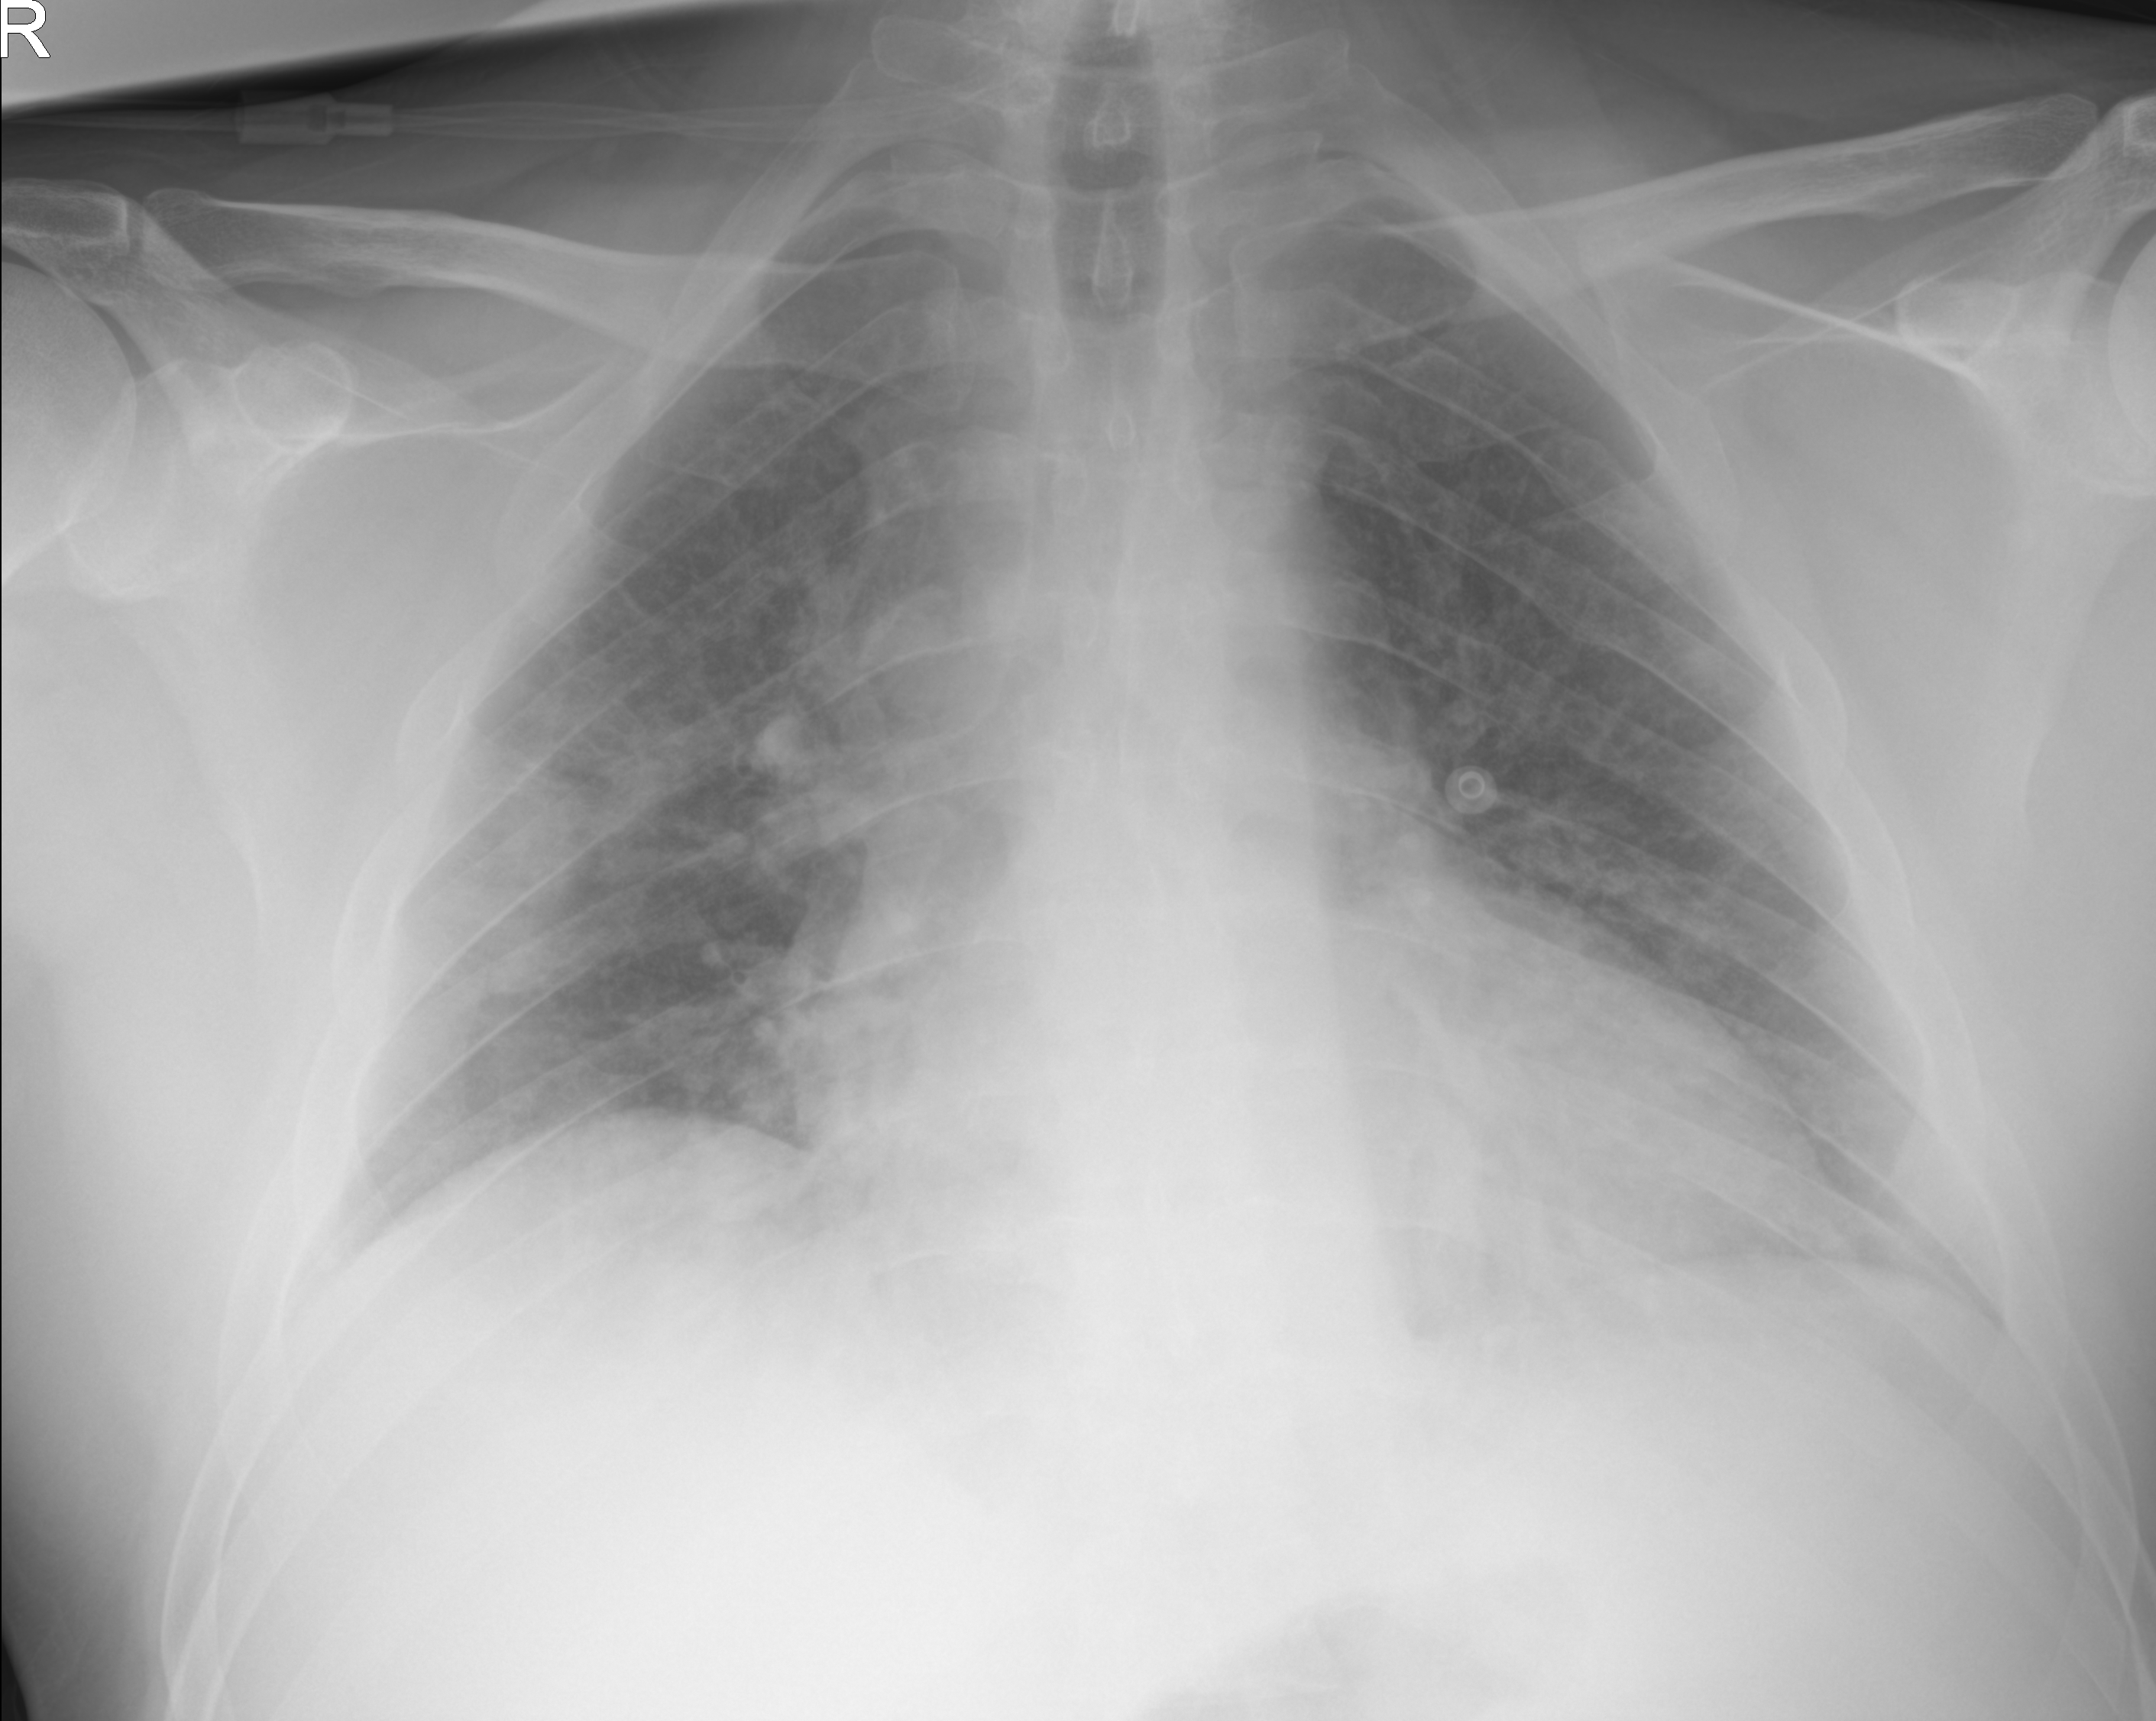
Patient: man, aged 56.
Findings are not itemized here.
CXR, AP.
The patient tested positive for COVID-19 on a nasopharyngeal swab.